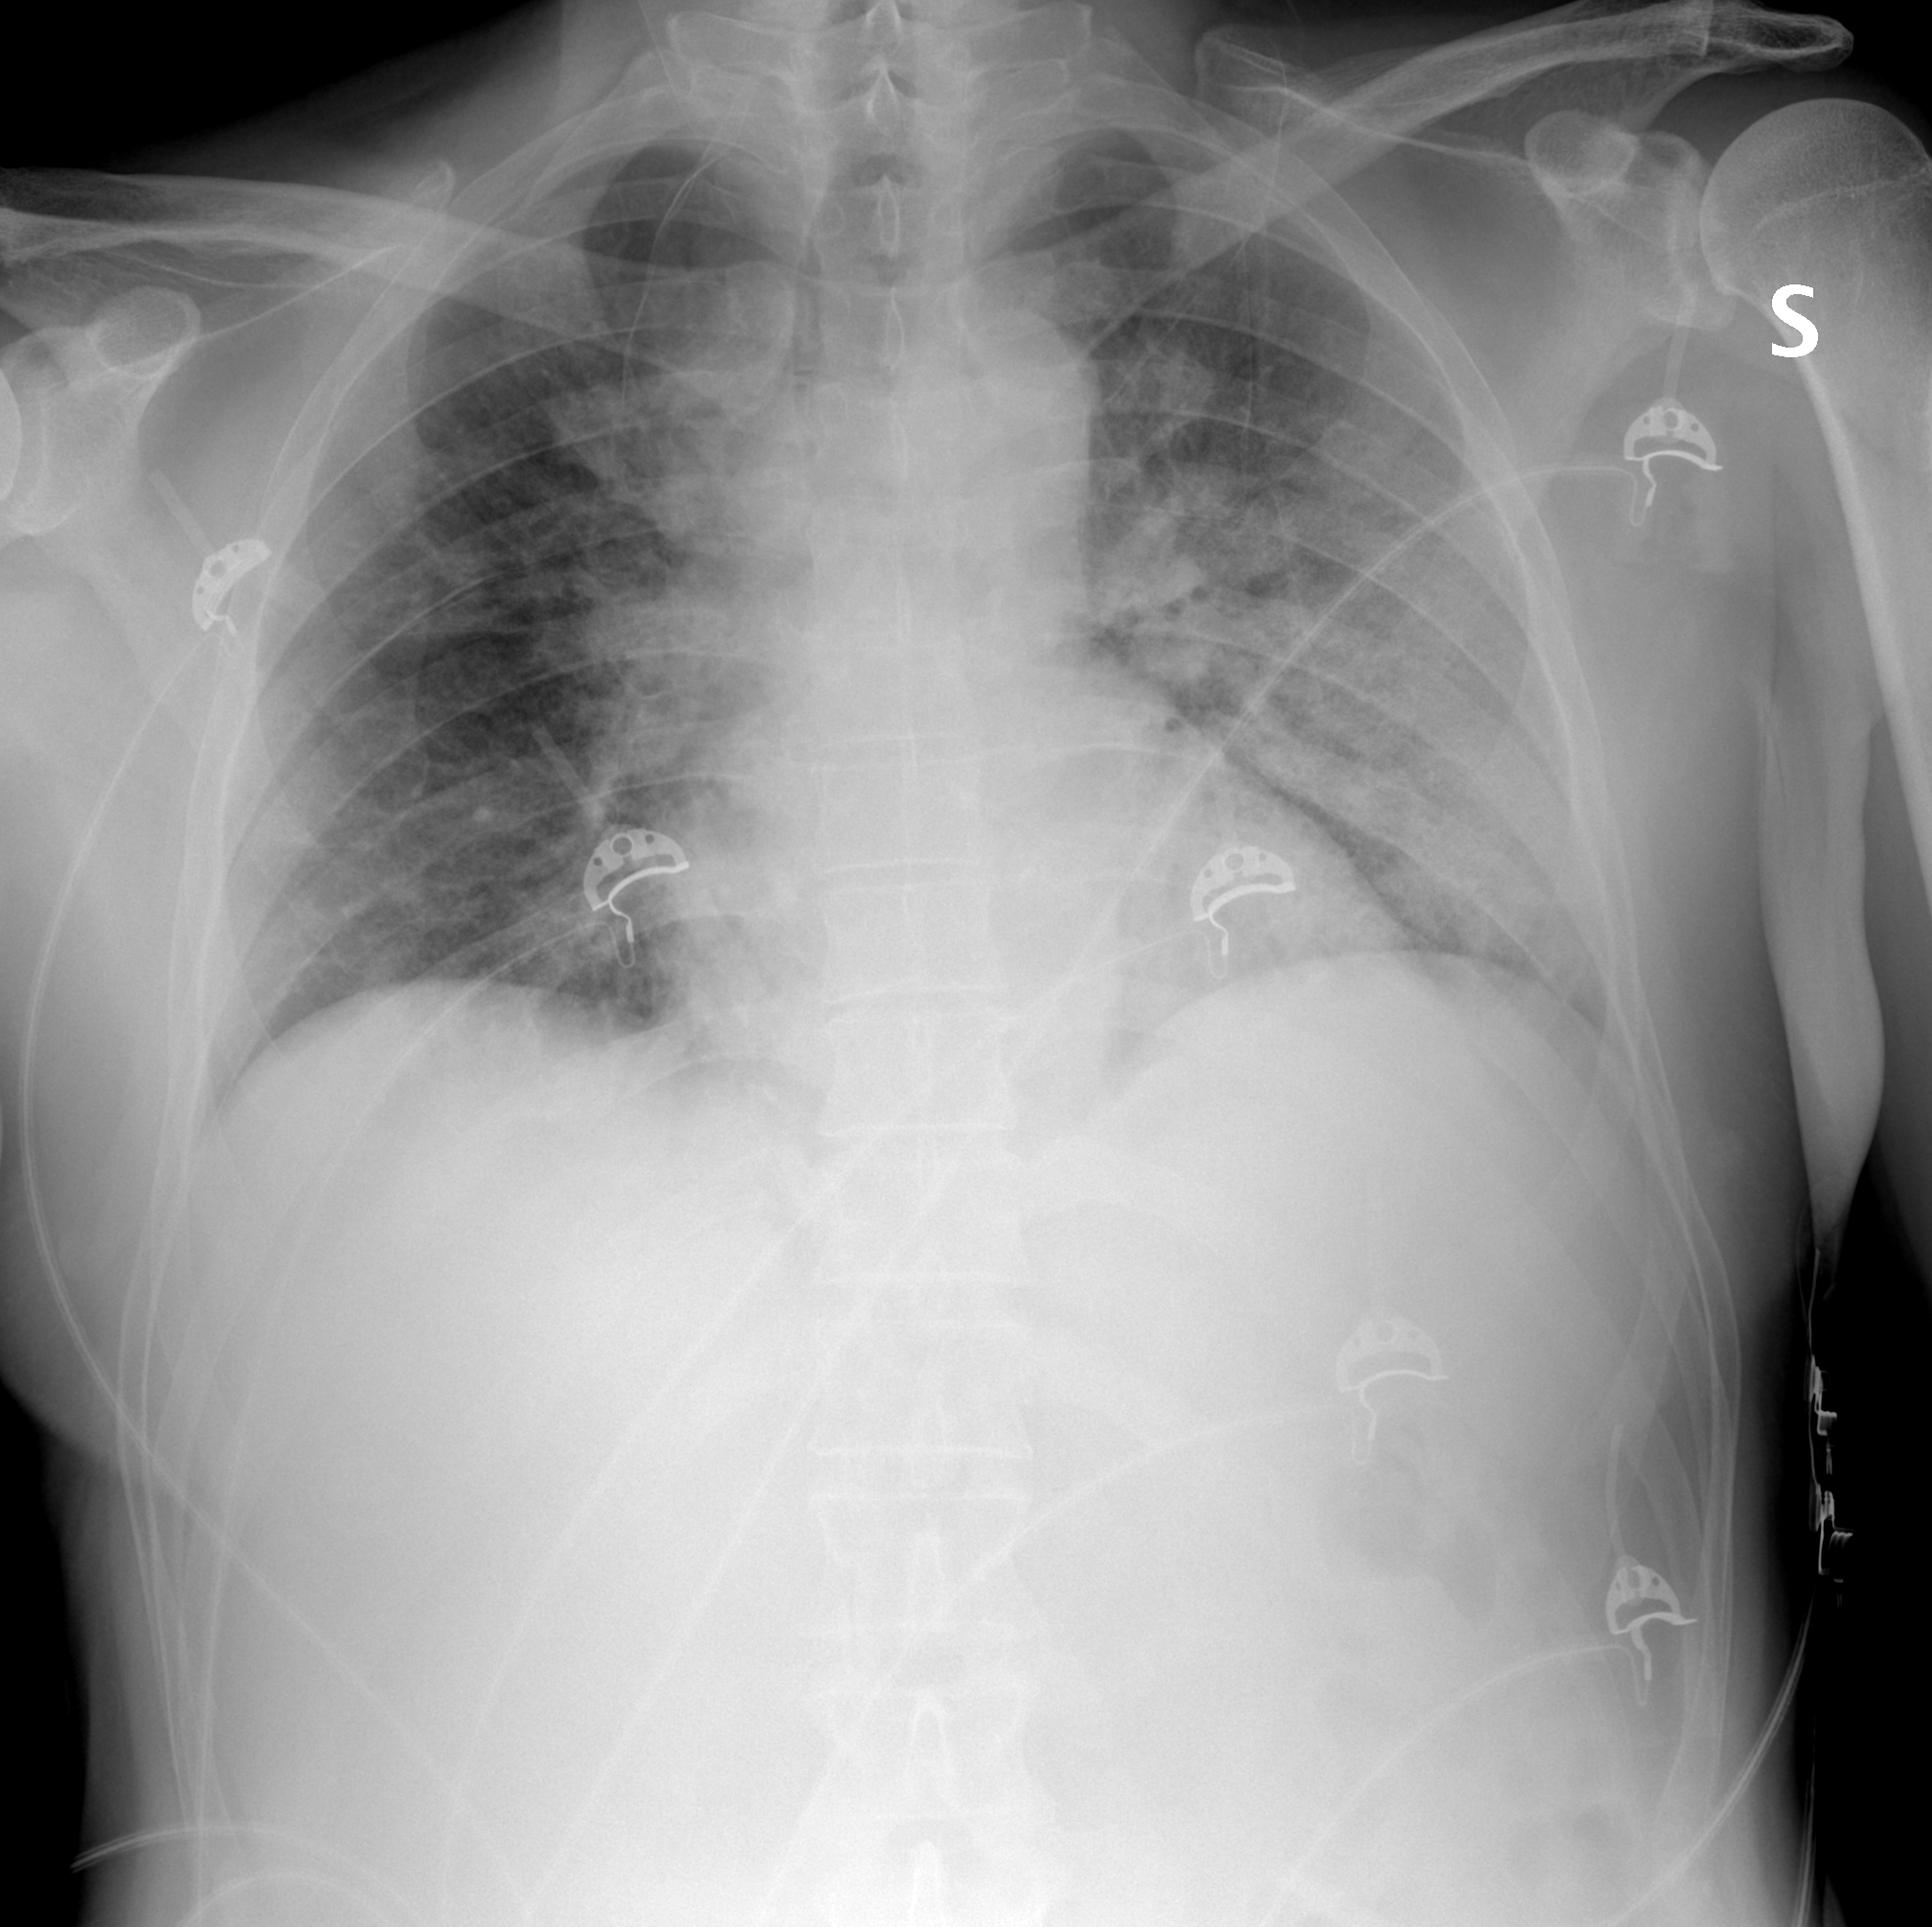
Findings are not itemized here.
Chest X-ray, AP (anteroposterior) projection.
The nasopharyngeal swab was positive for SARS-CoV-2.